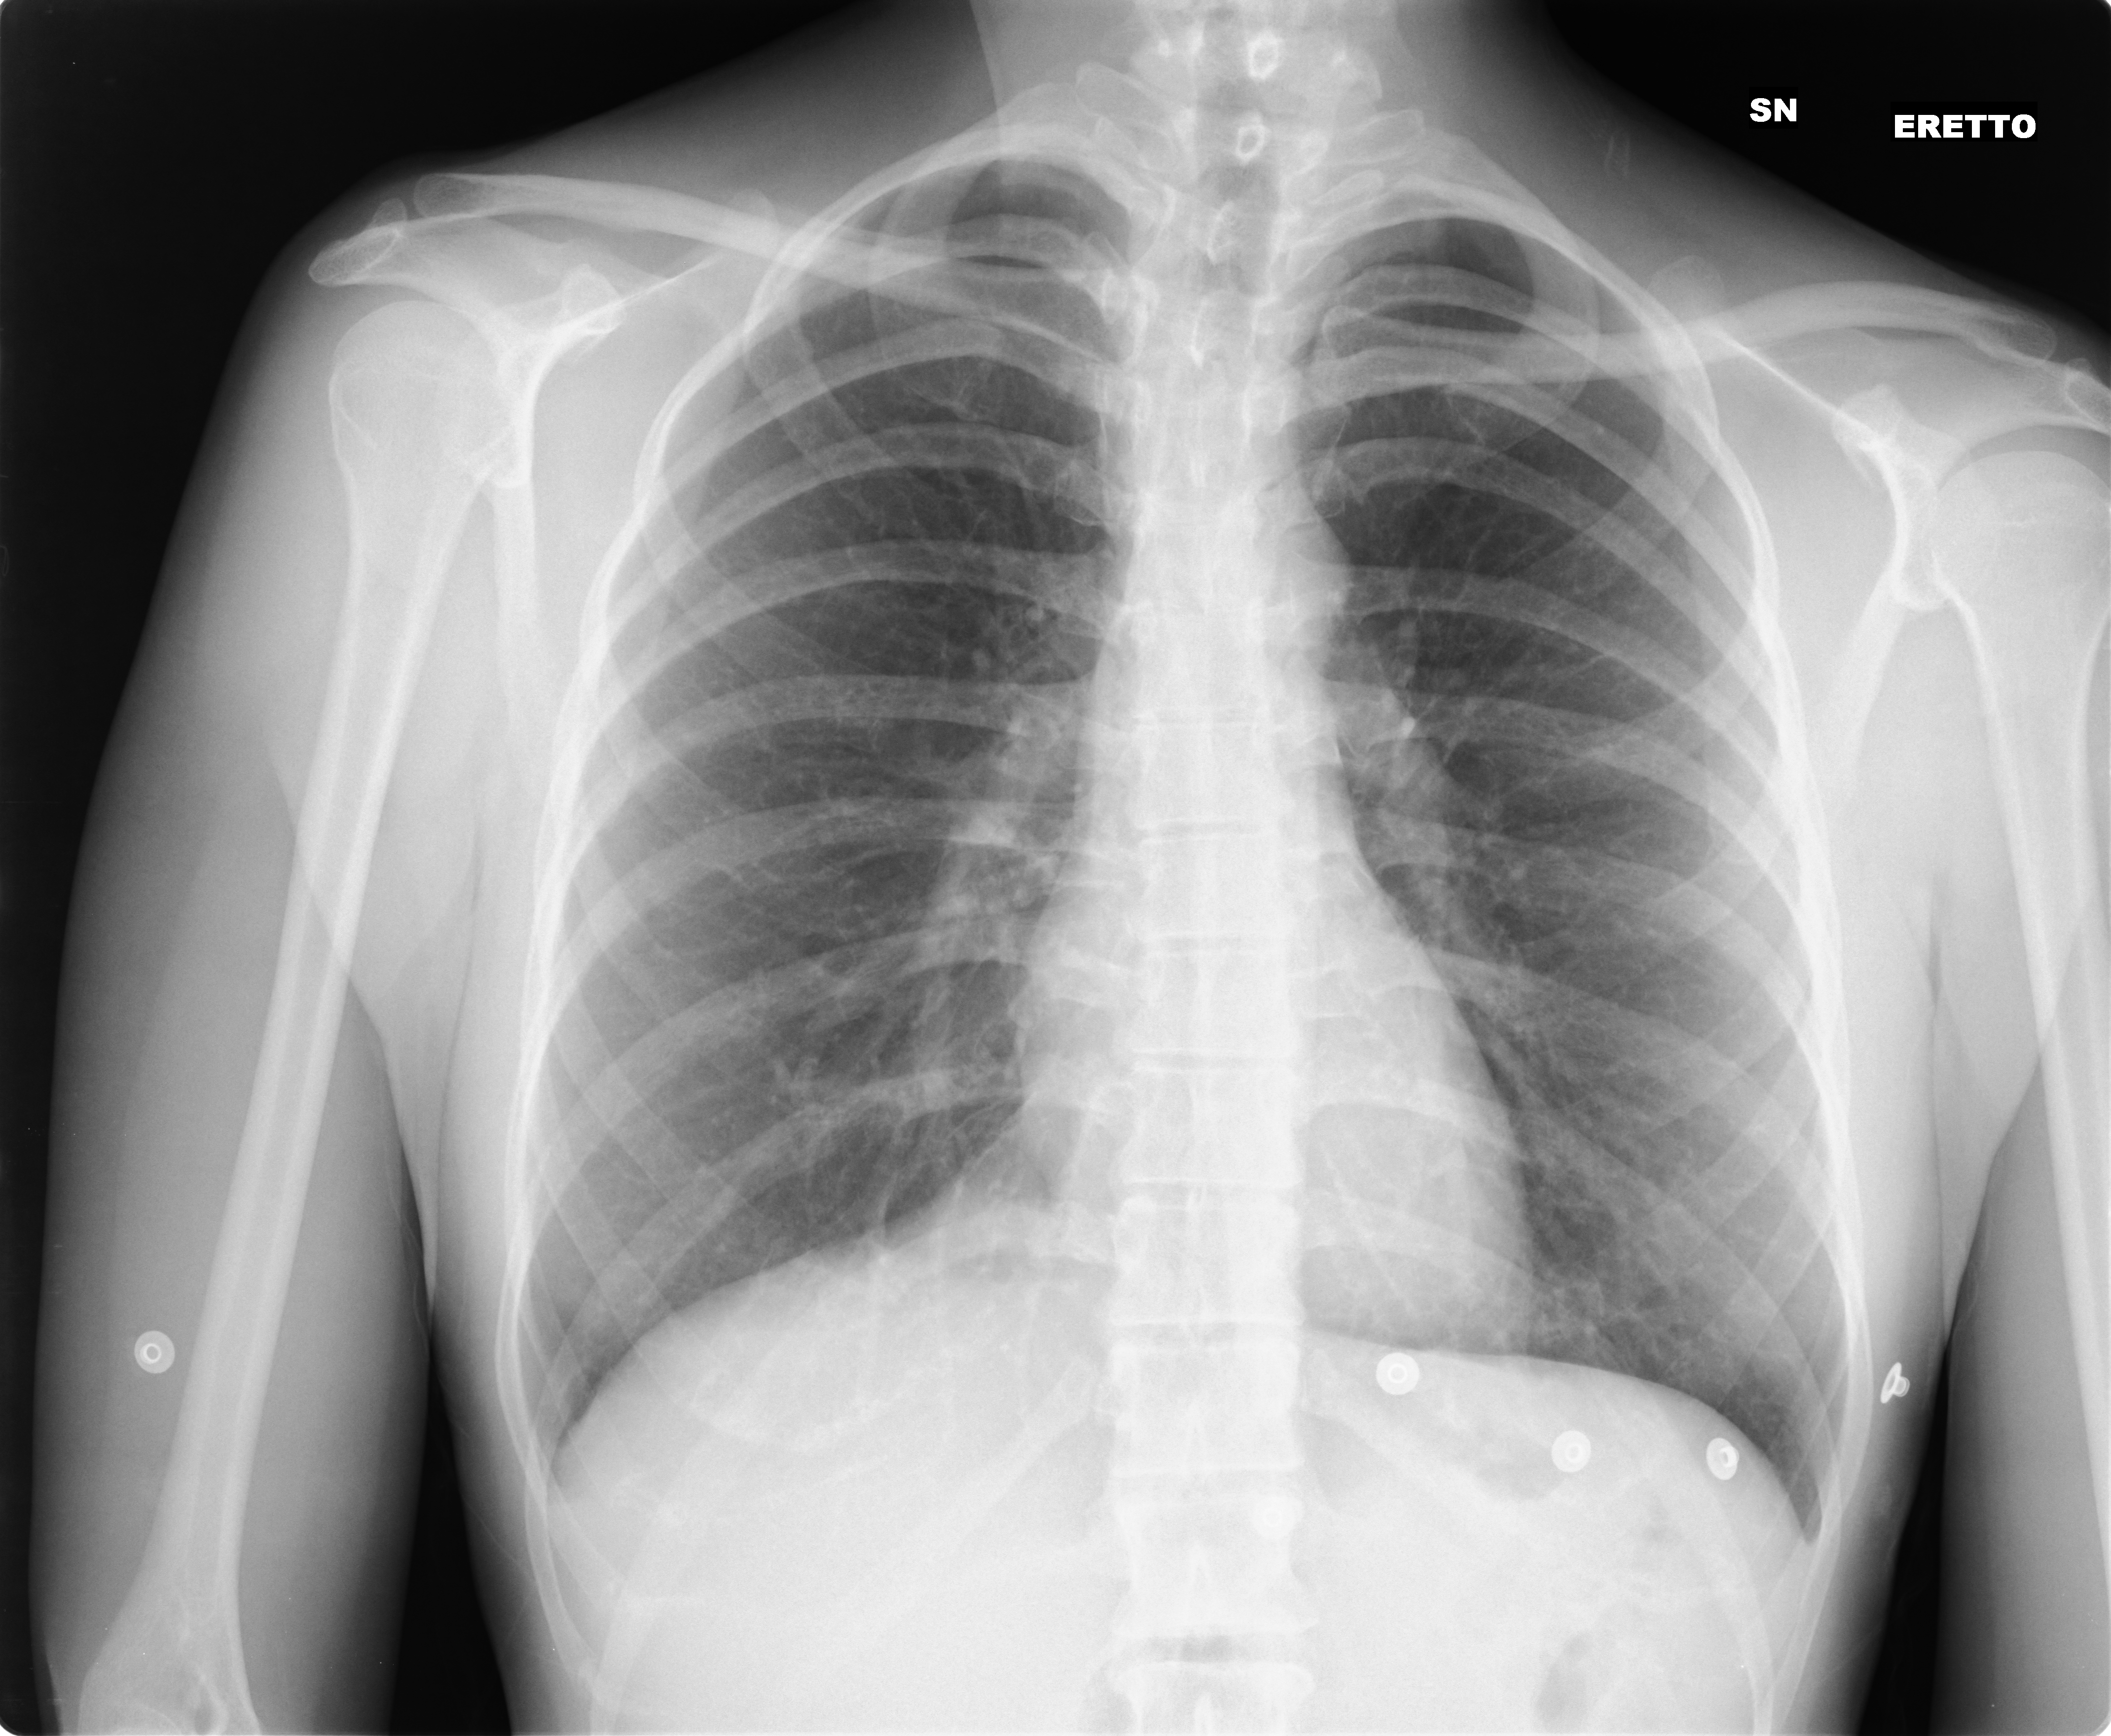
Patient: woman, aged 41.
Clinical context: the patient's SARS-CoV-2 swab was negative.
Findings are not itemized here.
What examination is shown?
Plain film of the chest.
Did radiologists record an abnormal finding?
No. Review by radiologists found no apparent lung pathology.